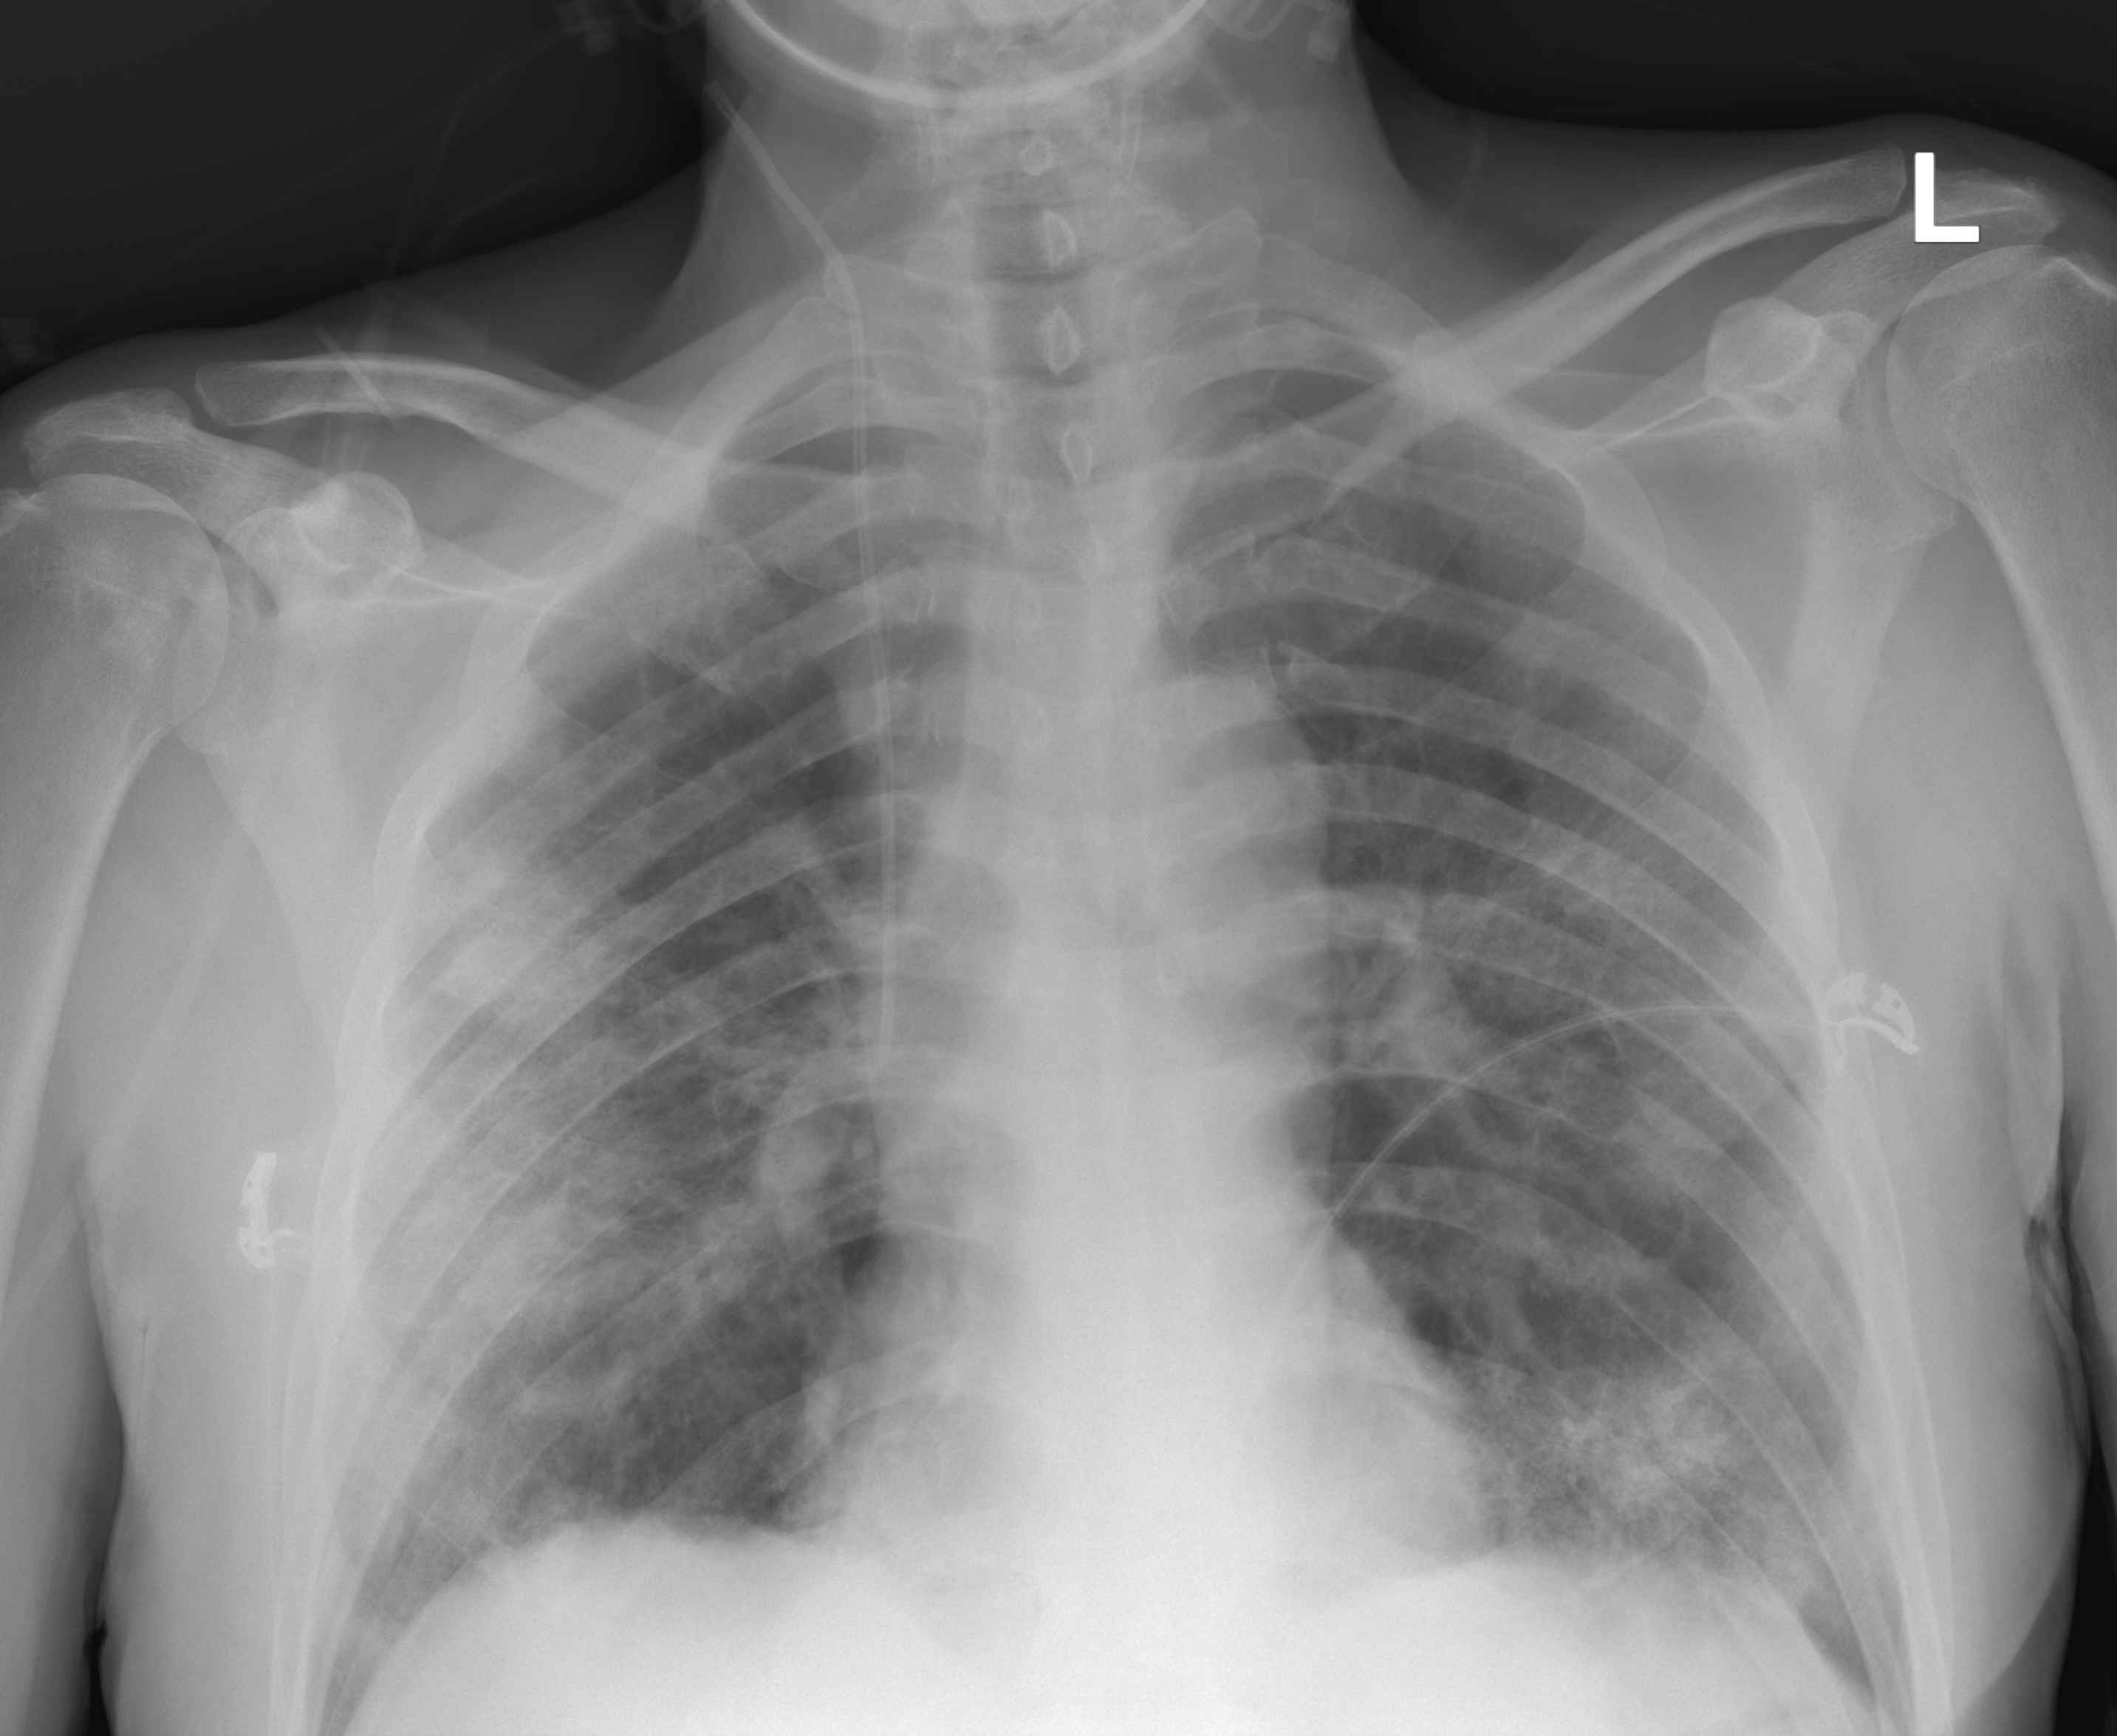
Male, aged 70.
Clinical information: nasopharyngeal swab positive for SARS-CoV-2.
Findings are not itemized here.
CXR, AP.
The examination was labelled abnormal.